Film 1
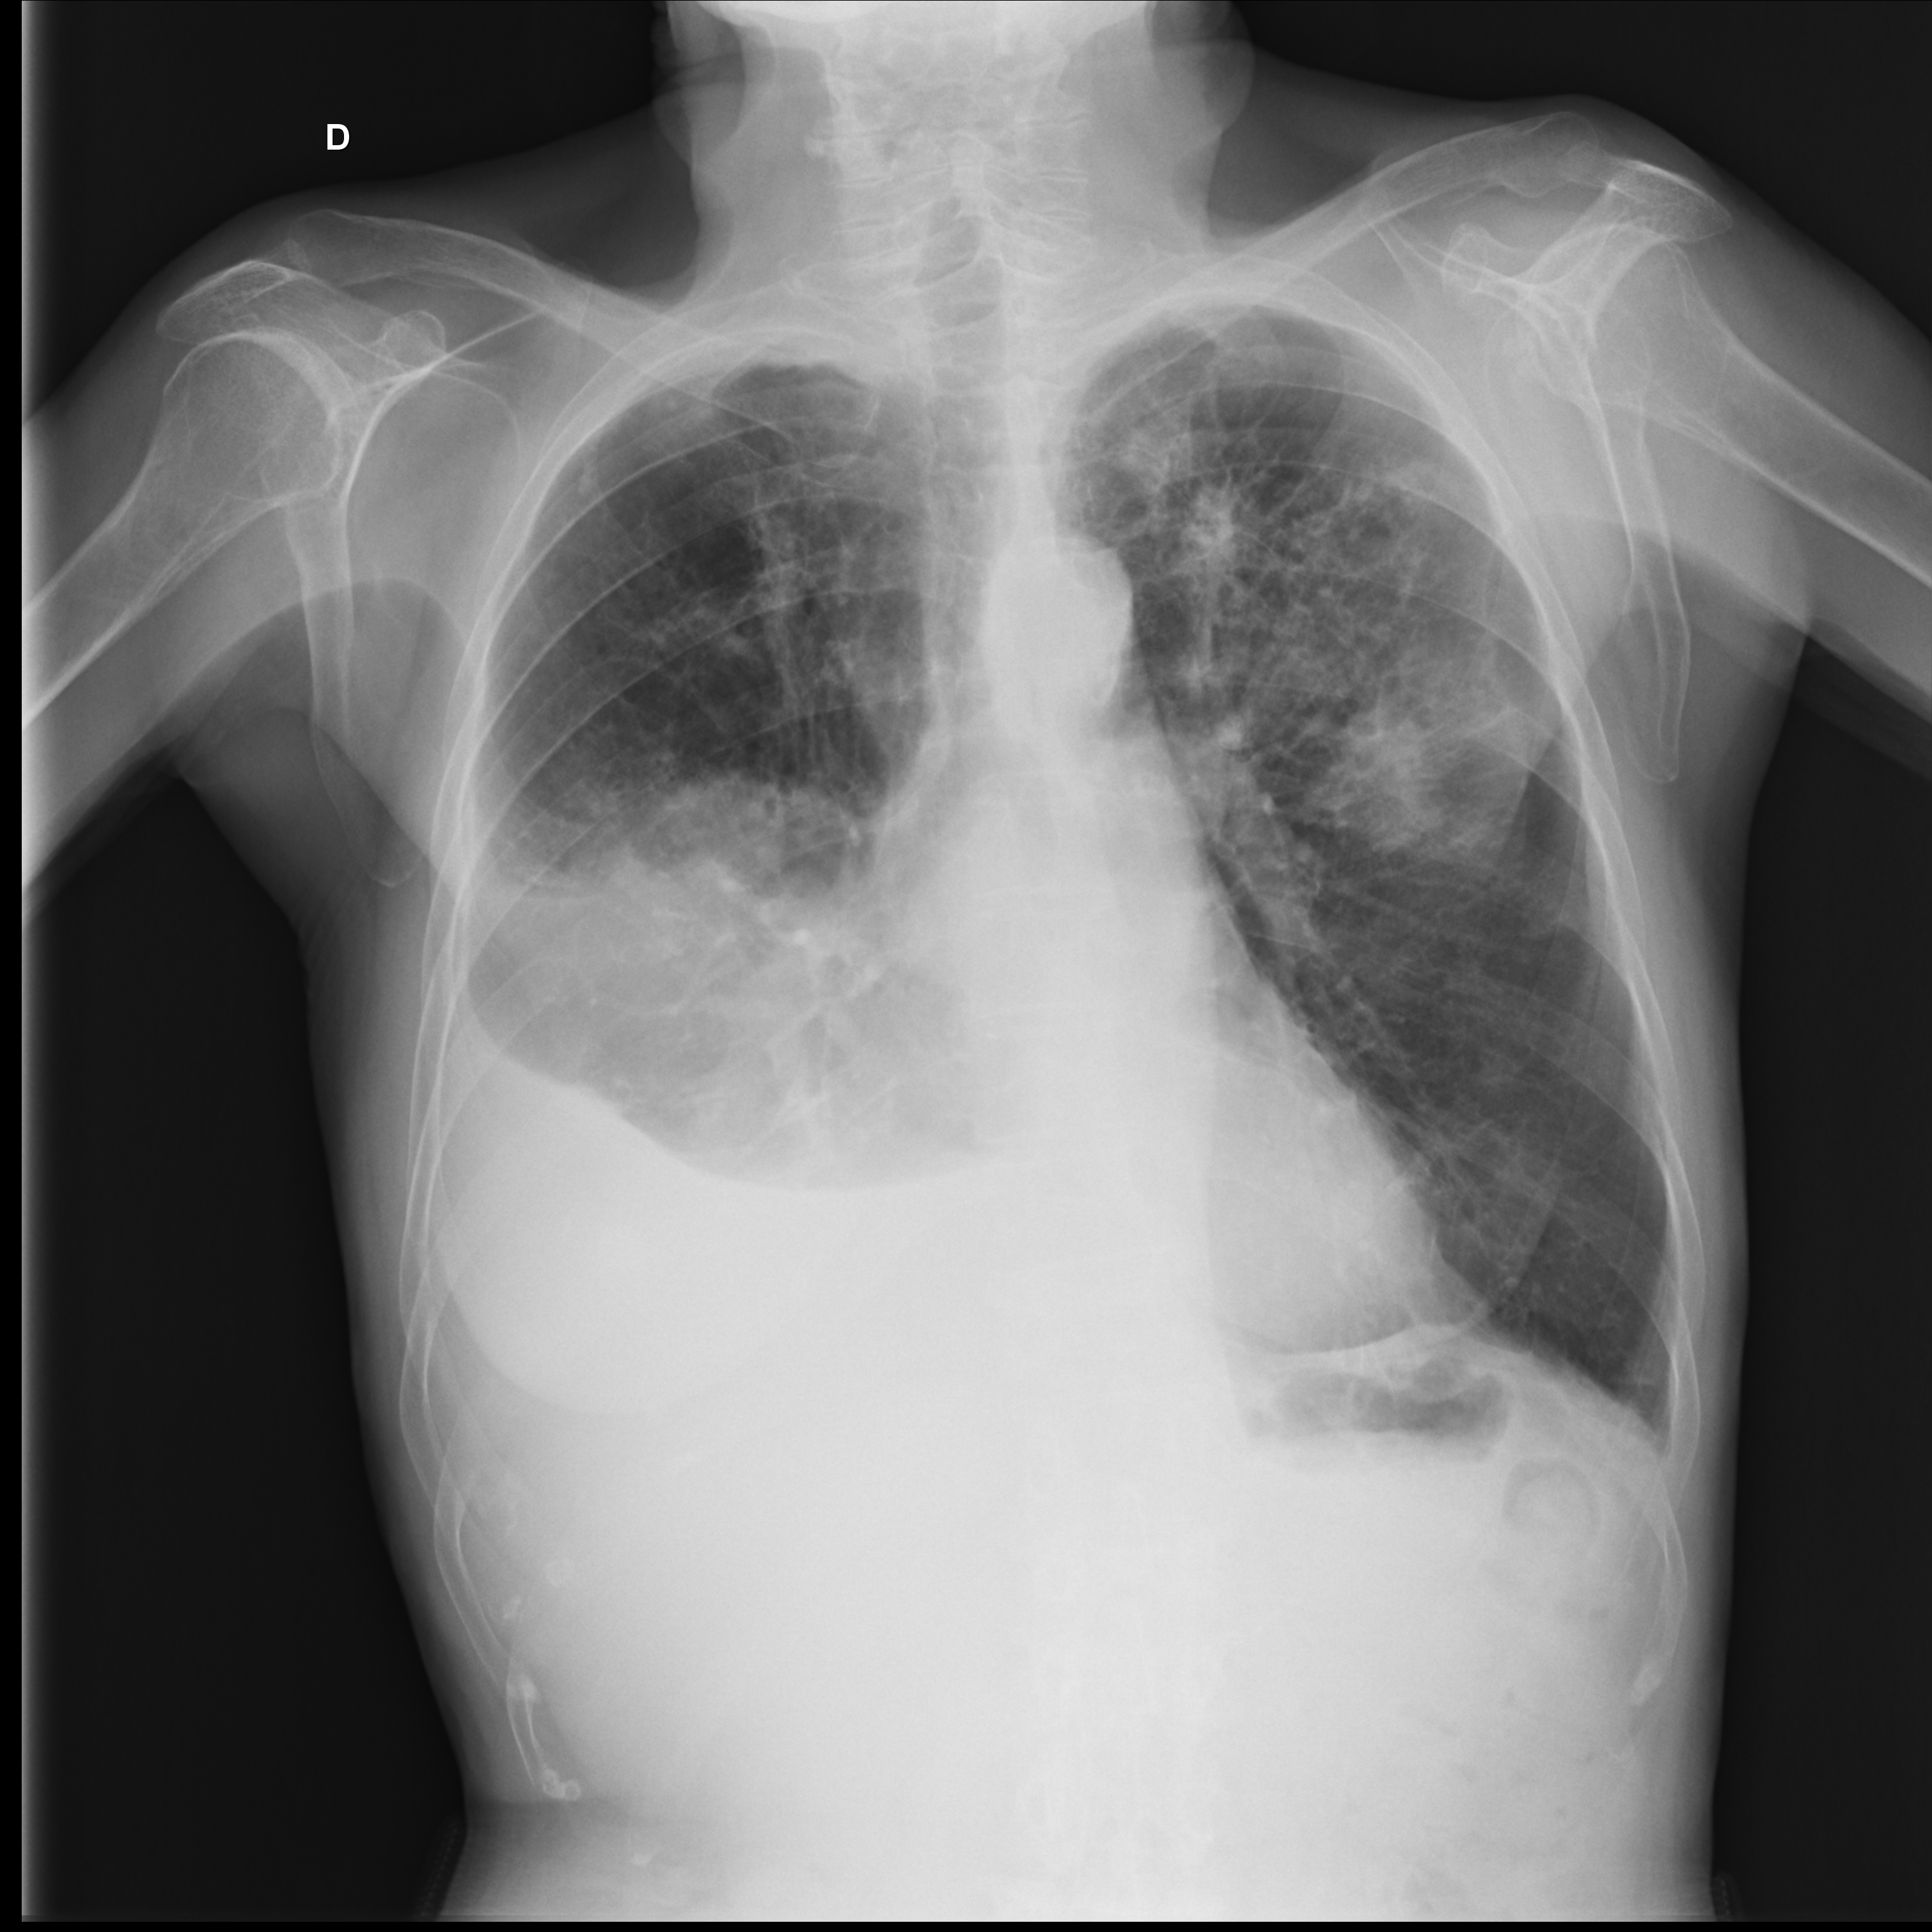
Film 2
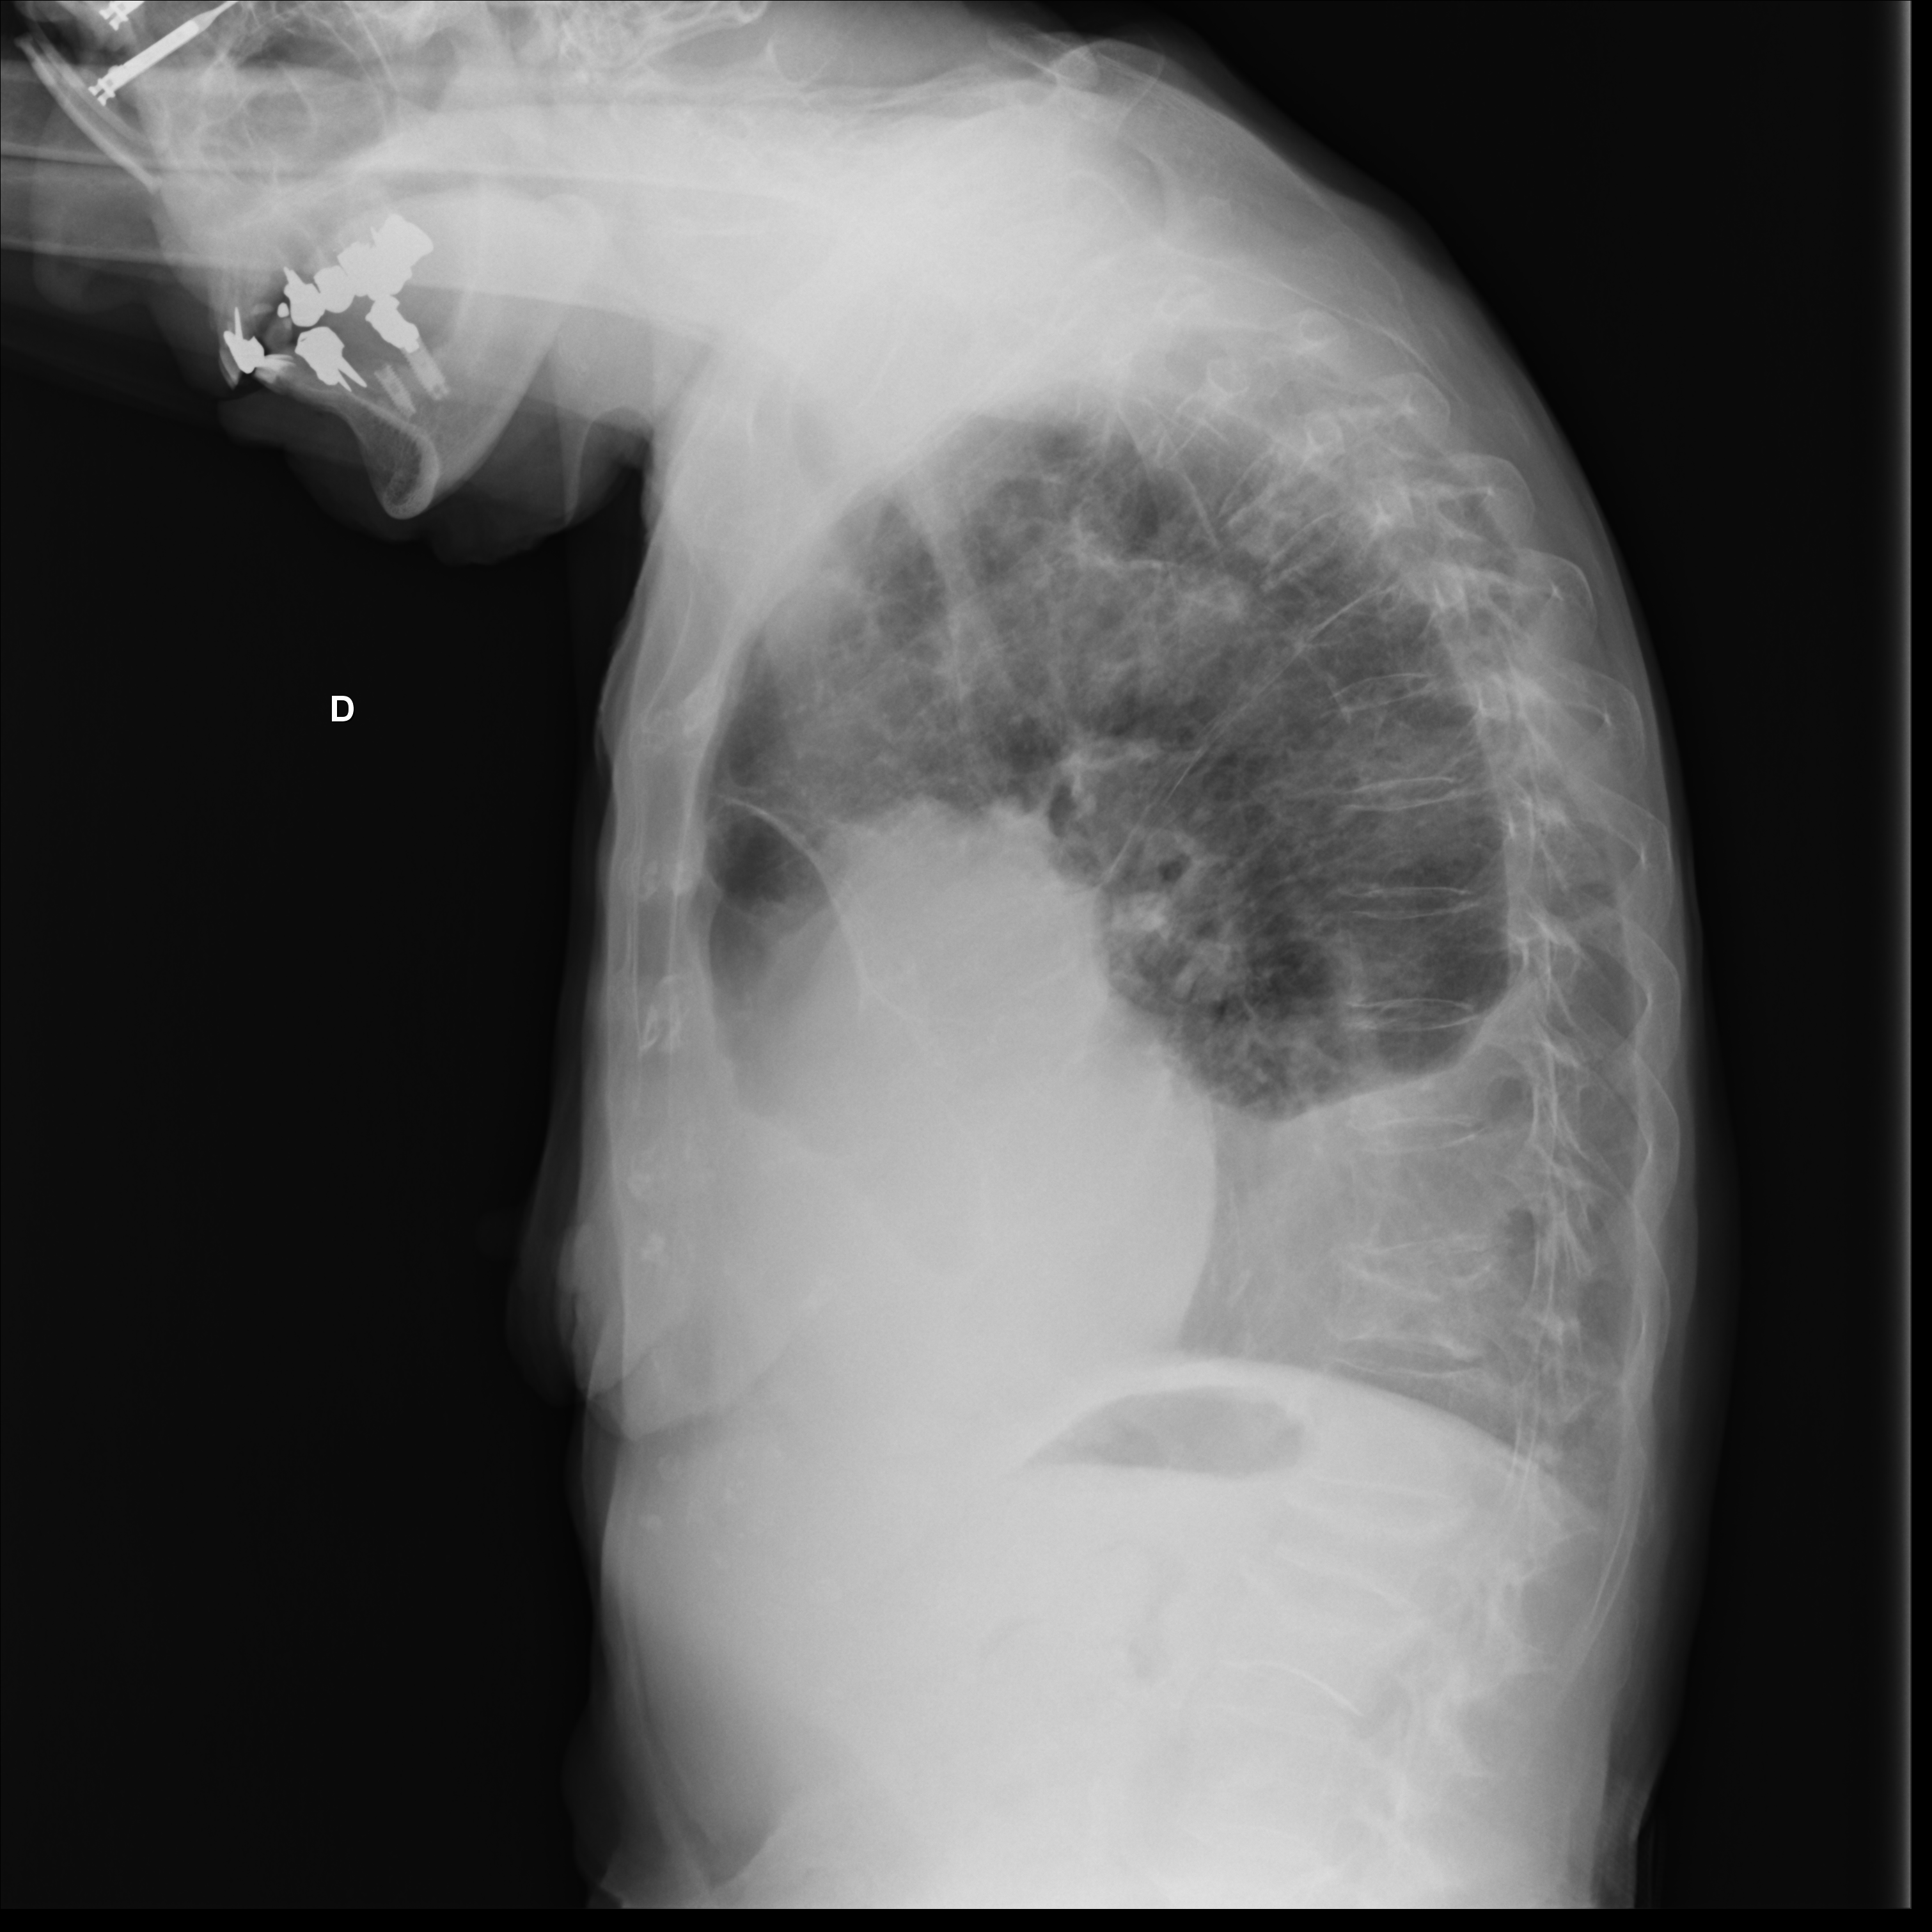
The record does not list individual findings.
Chest radiographs from one examination: PA (Film 1), lateral (Film 2).
The nasopharyngeal swab was negative for SARS-CoV-2.
The examination was classed as showing a radiological finding.